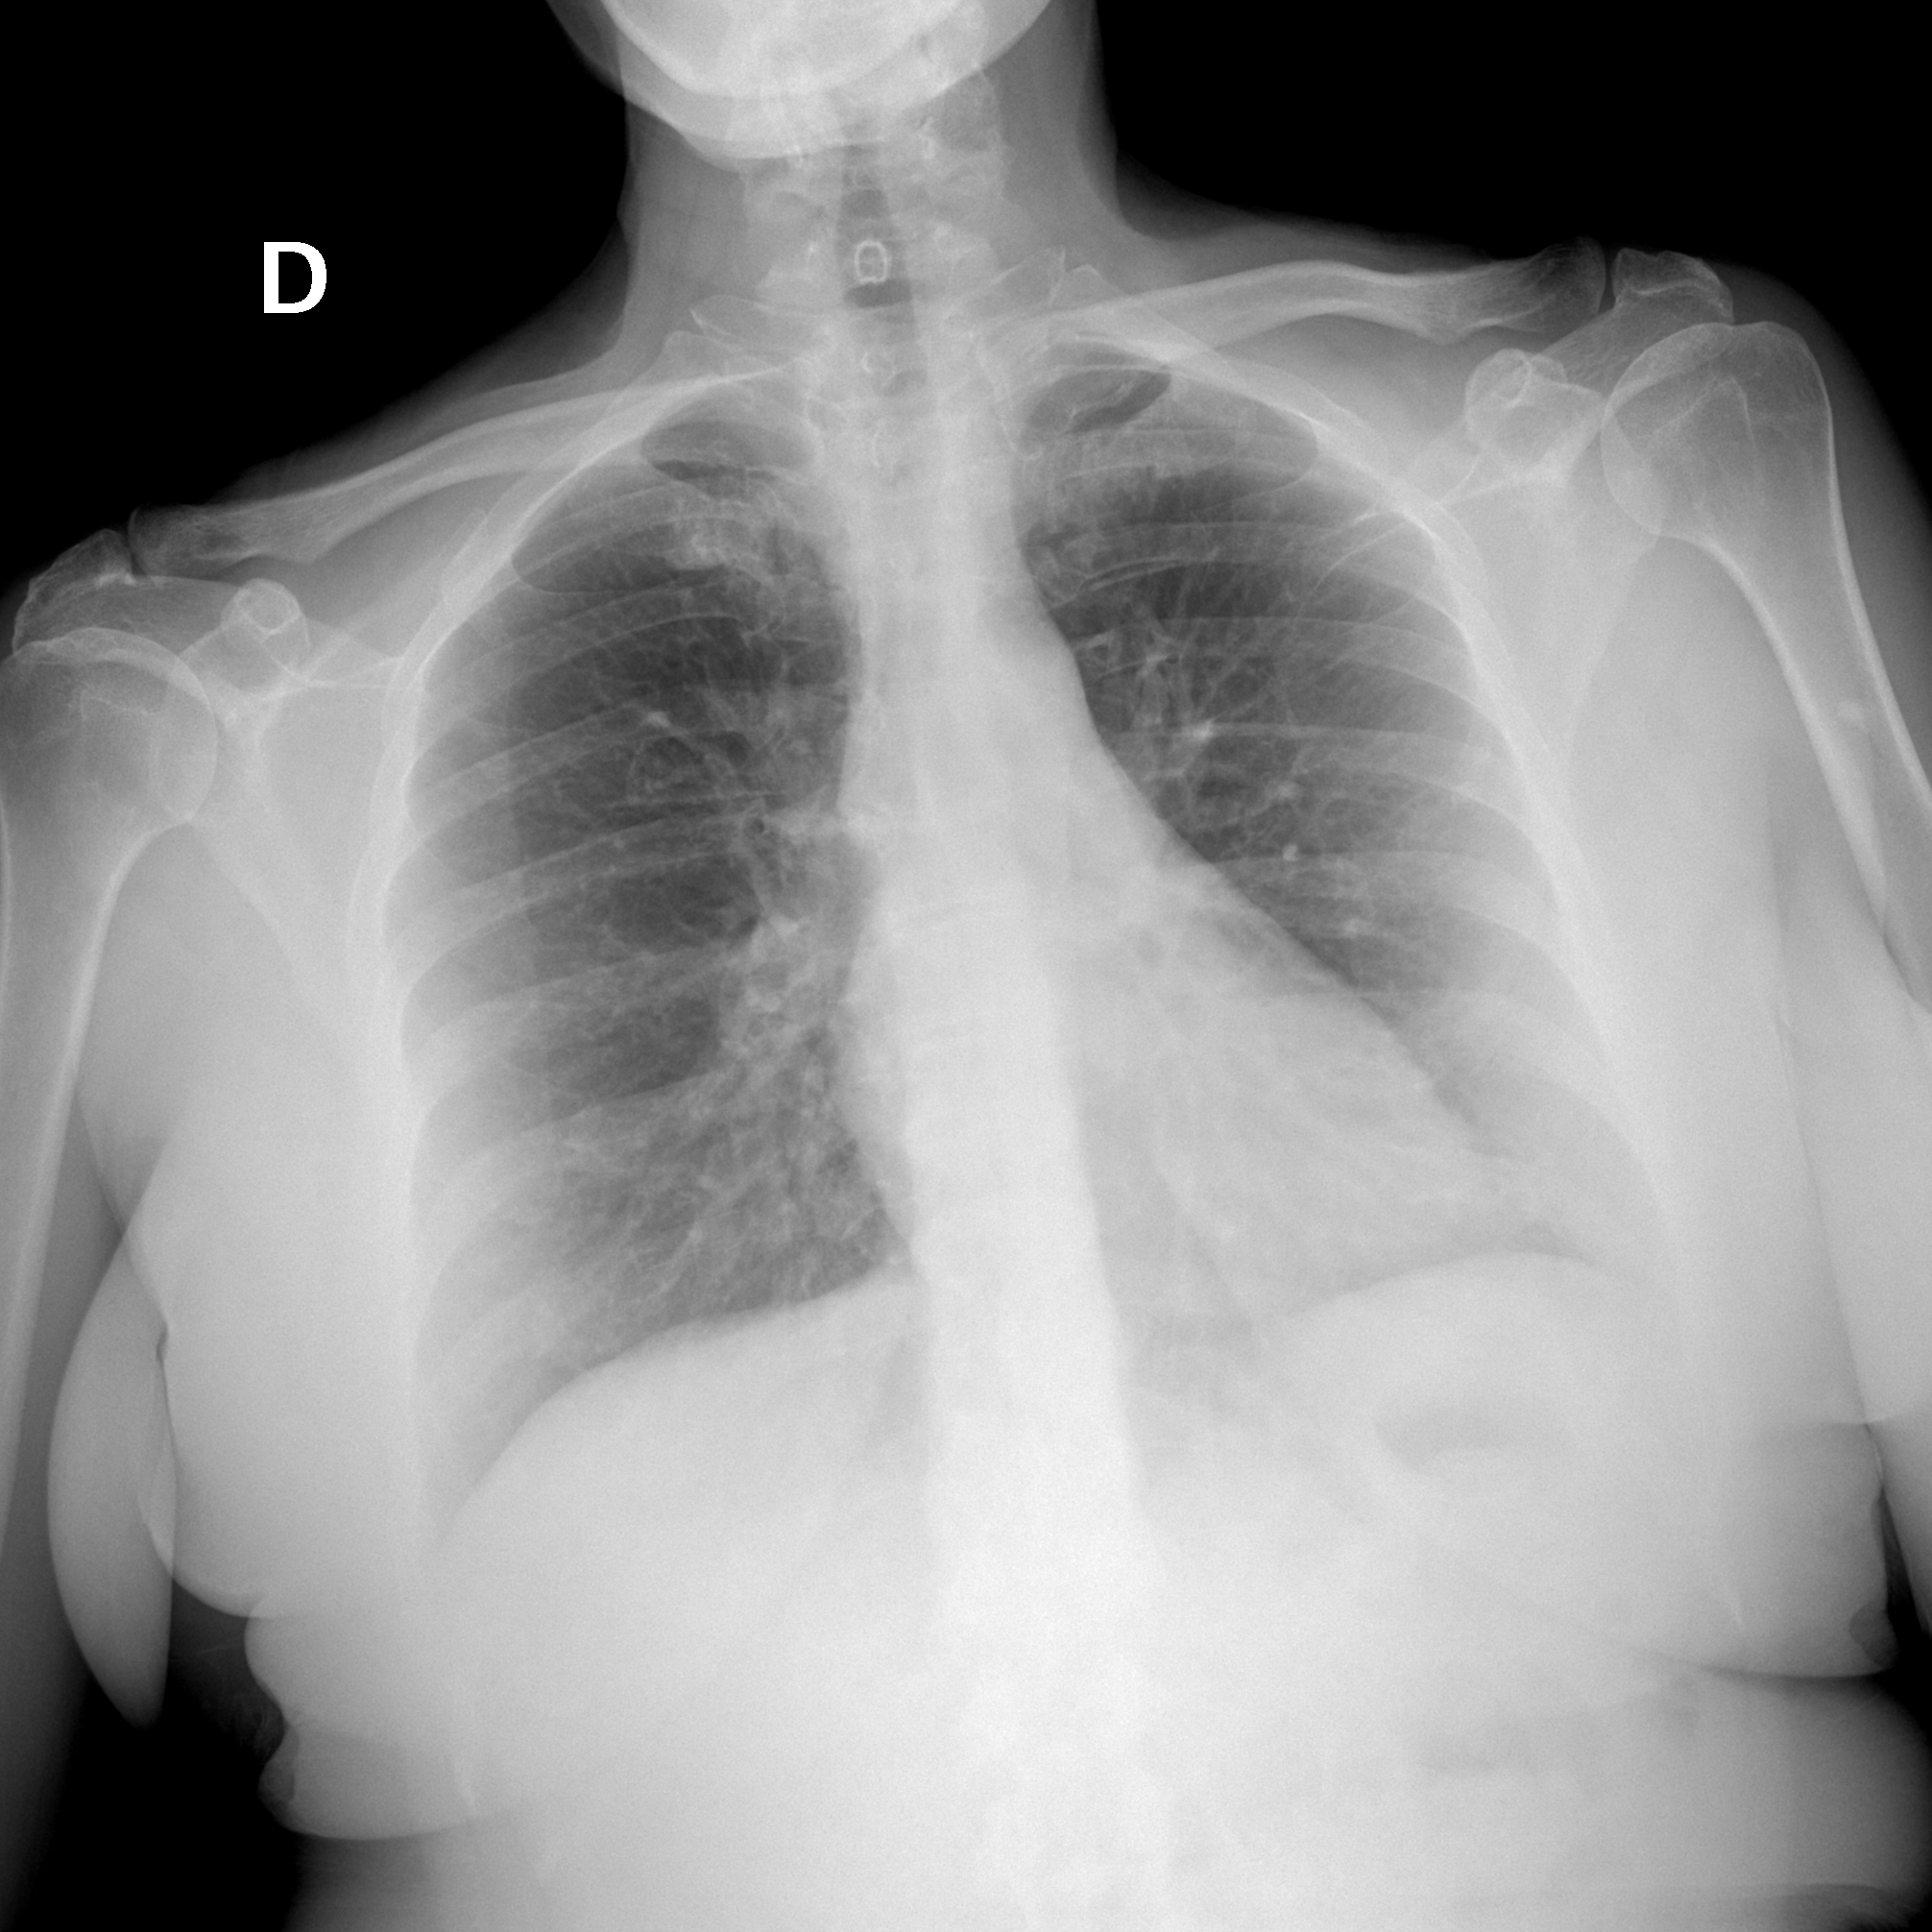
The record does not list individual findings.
Chest radiograph, AP view.
The patient tested positive for COVID-19 on a nasopharyngeal swab.